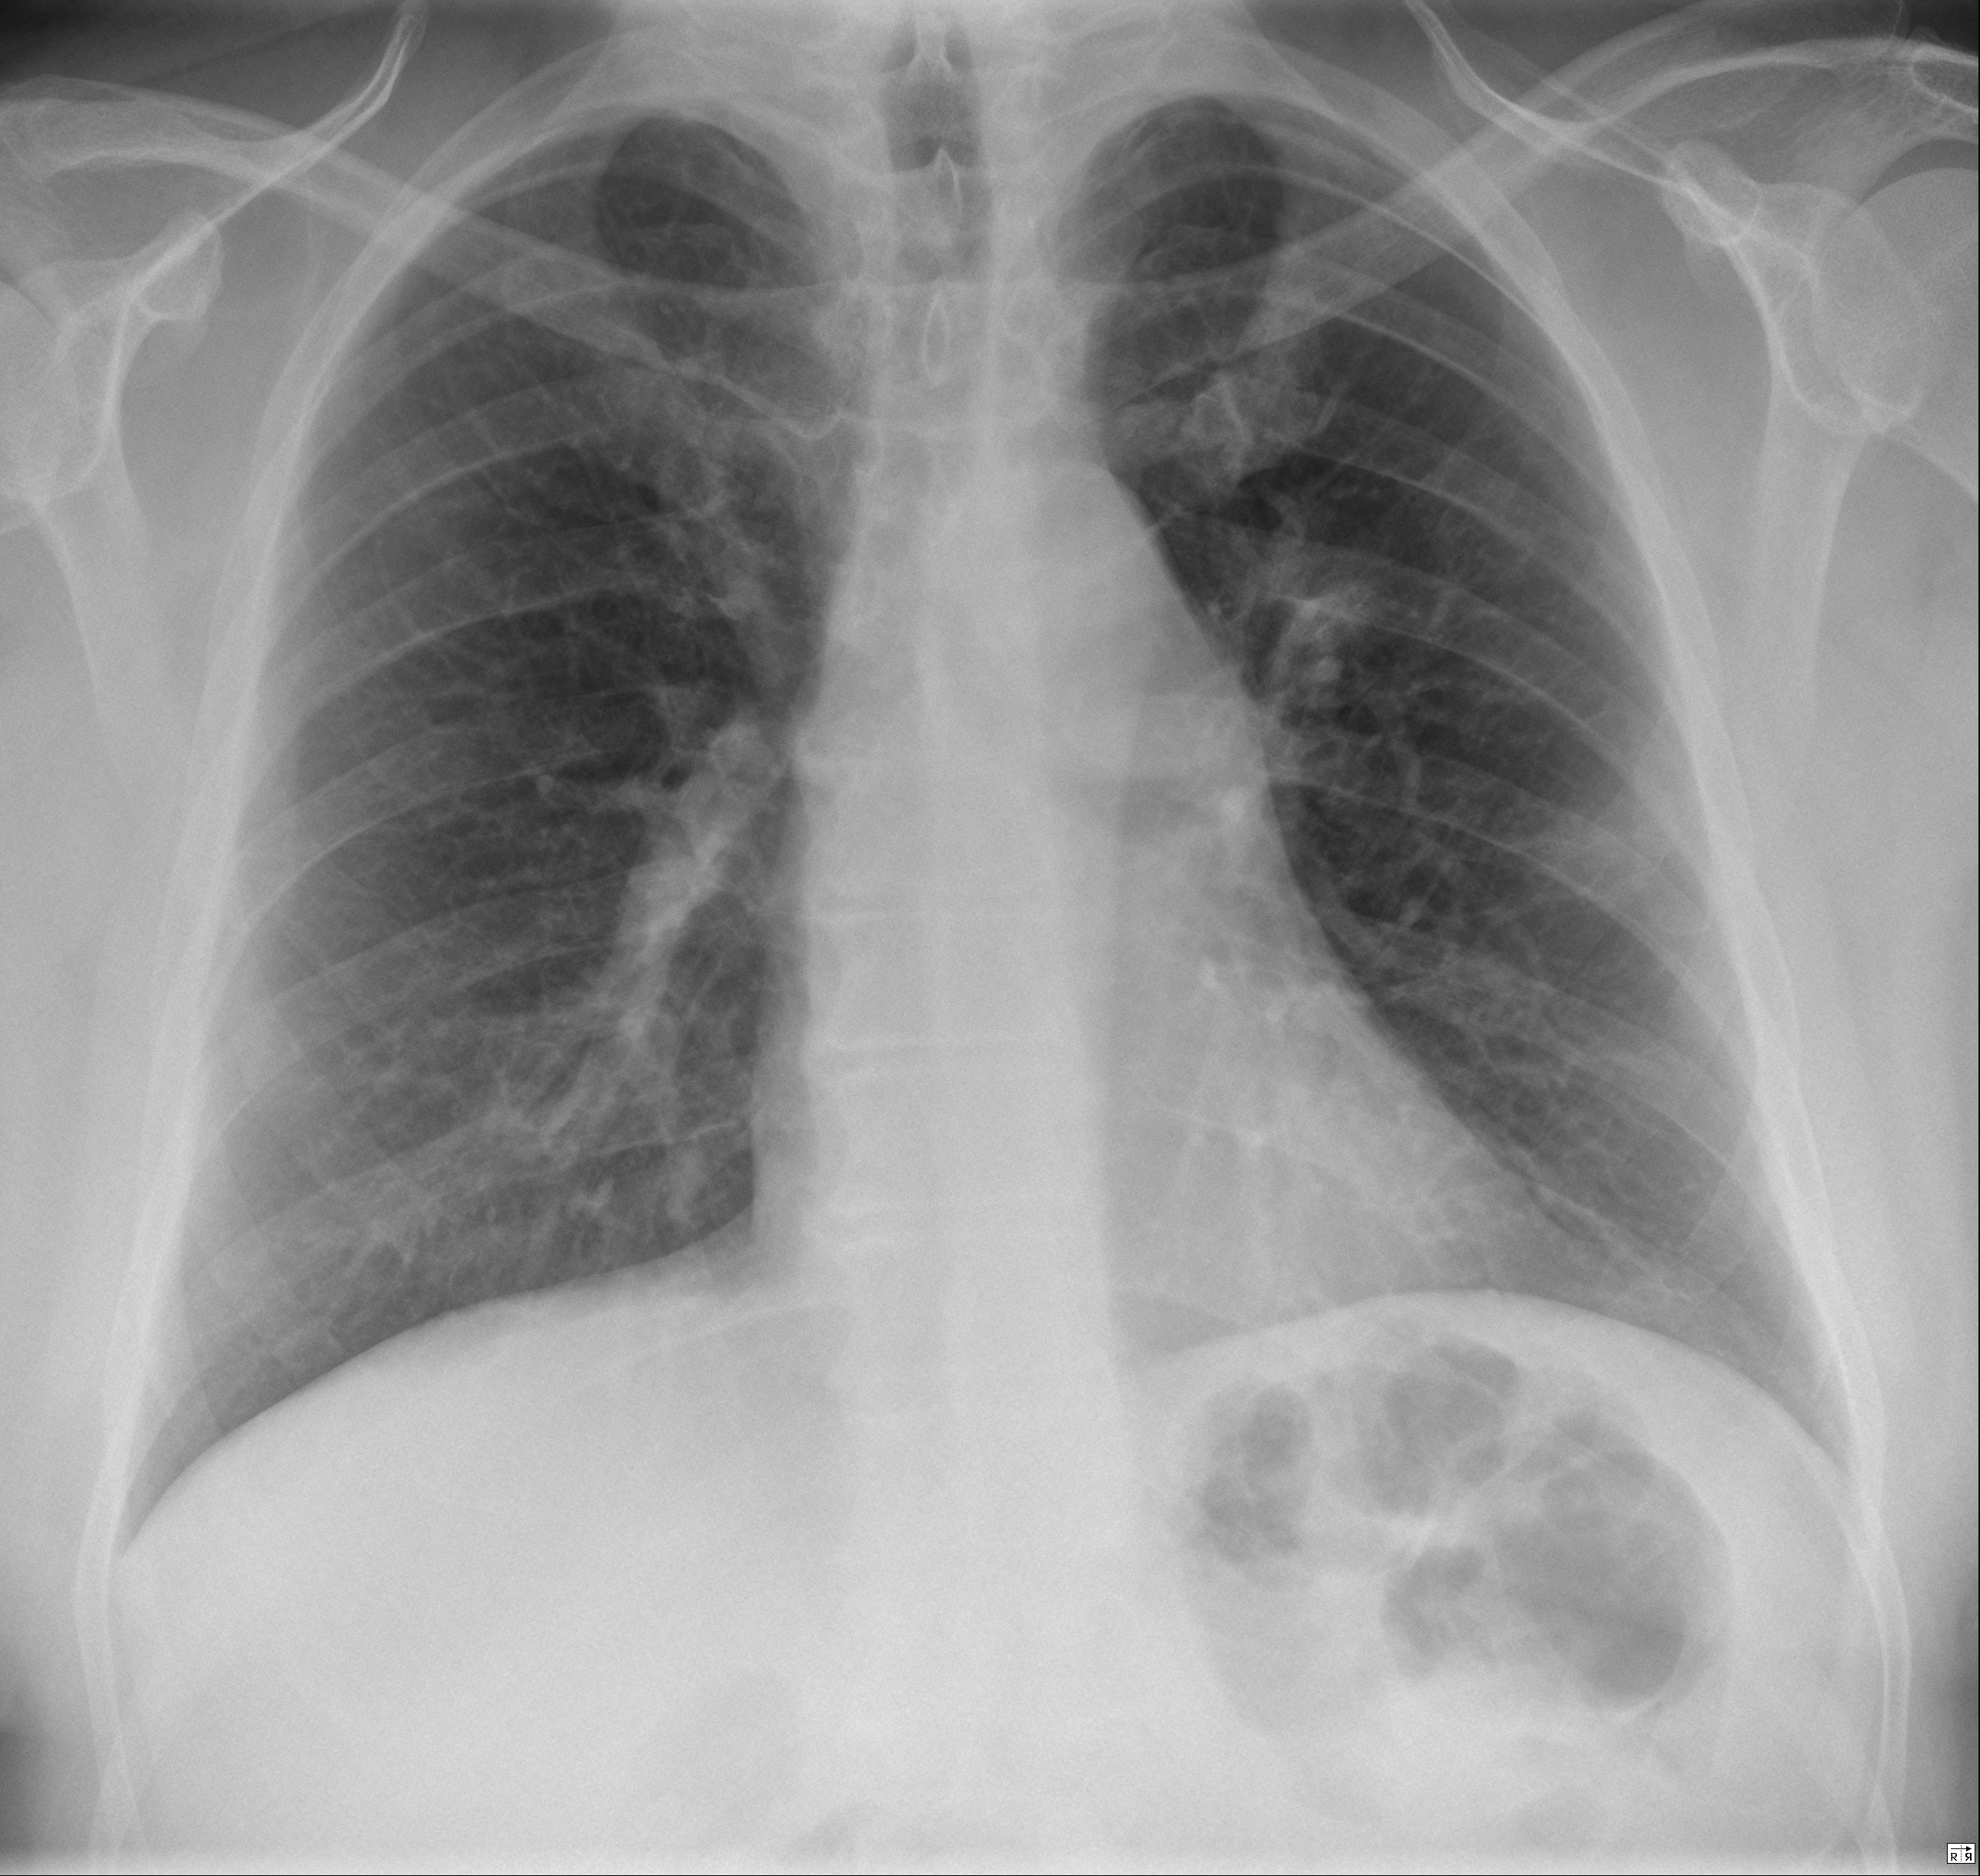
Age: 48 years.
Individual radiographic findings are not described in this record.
{"exam": "CXR", "projection": "posteroanterior (PA)", "sex": "male", "covid19_swab": "positive (virus detected)"}